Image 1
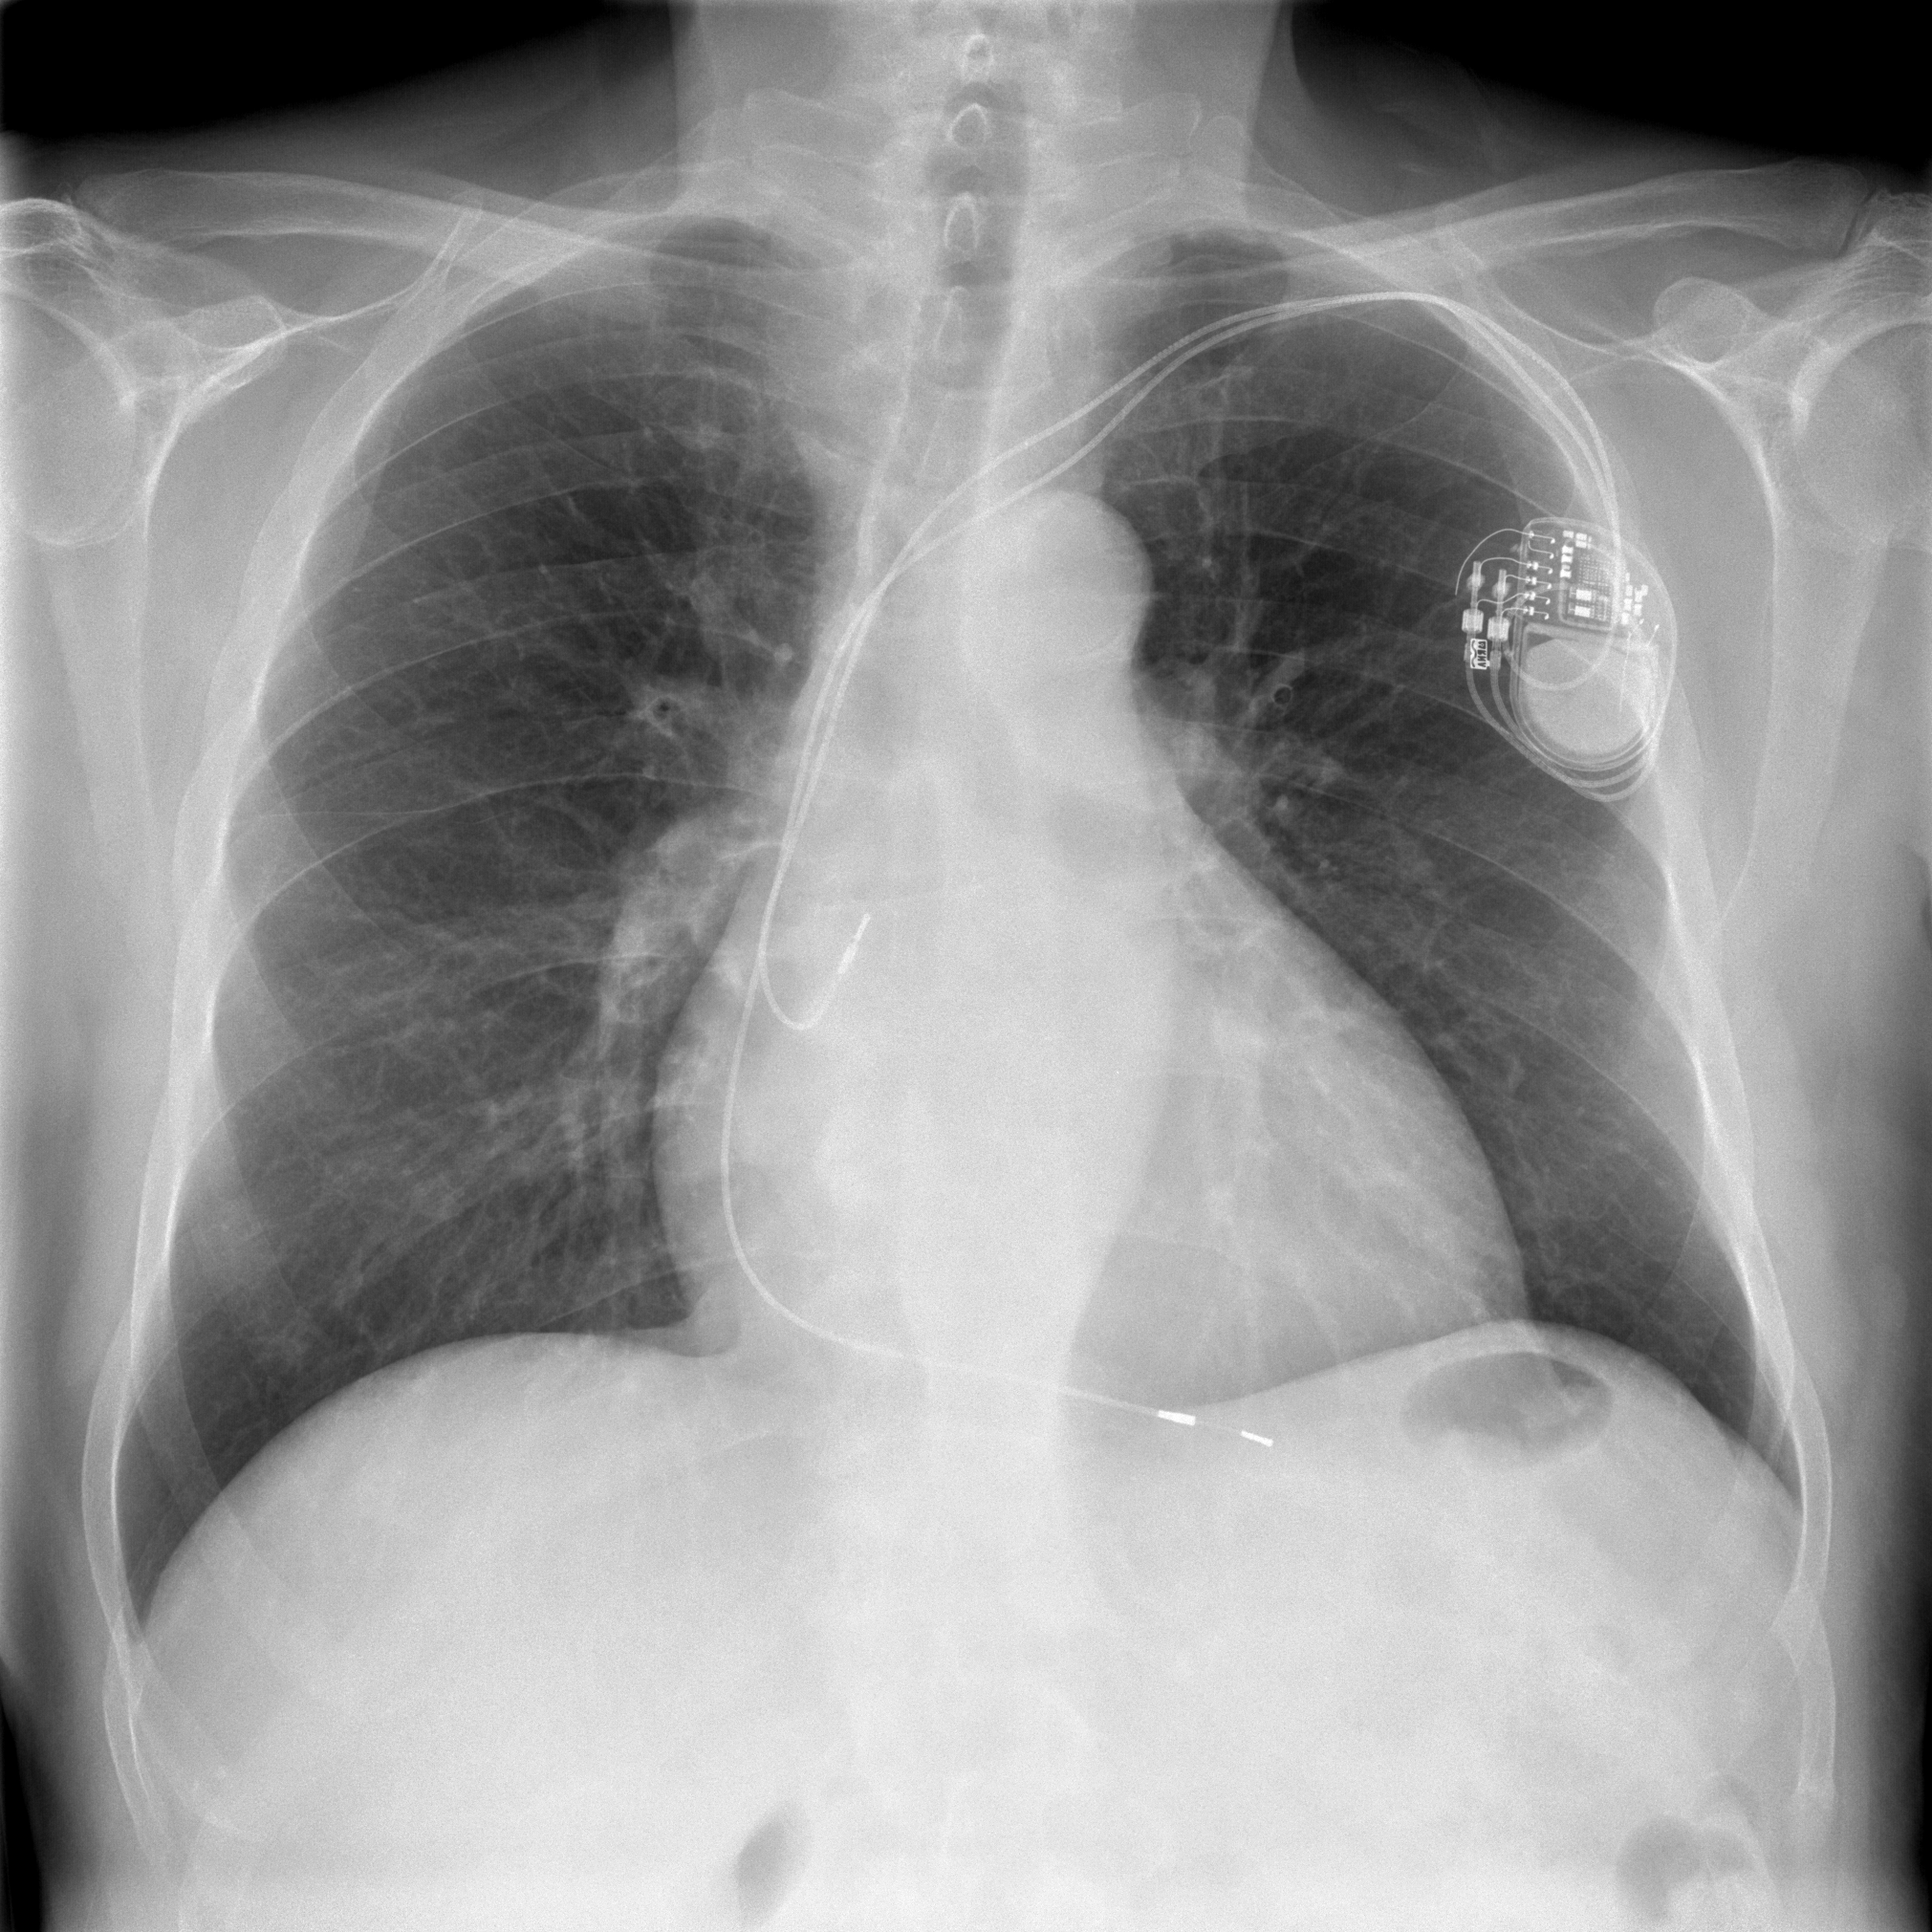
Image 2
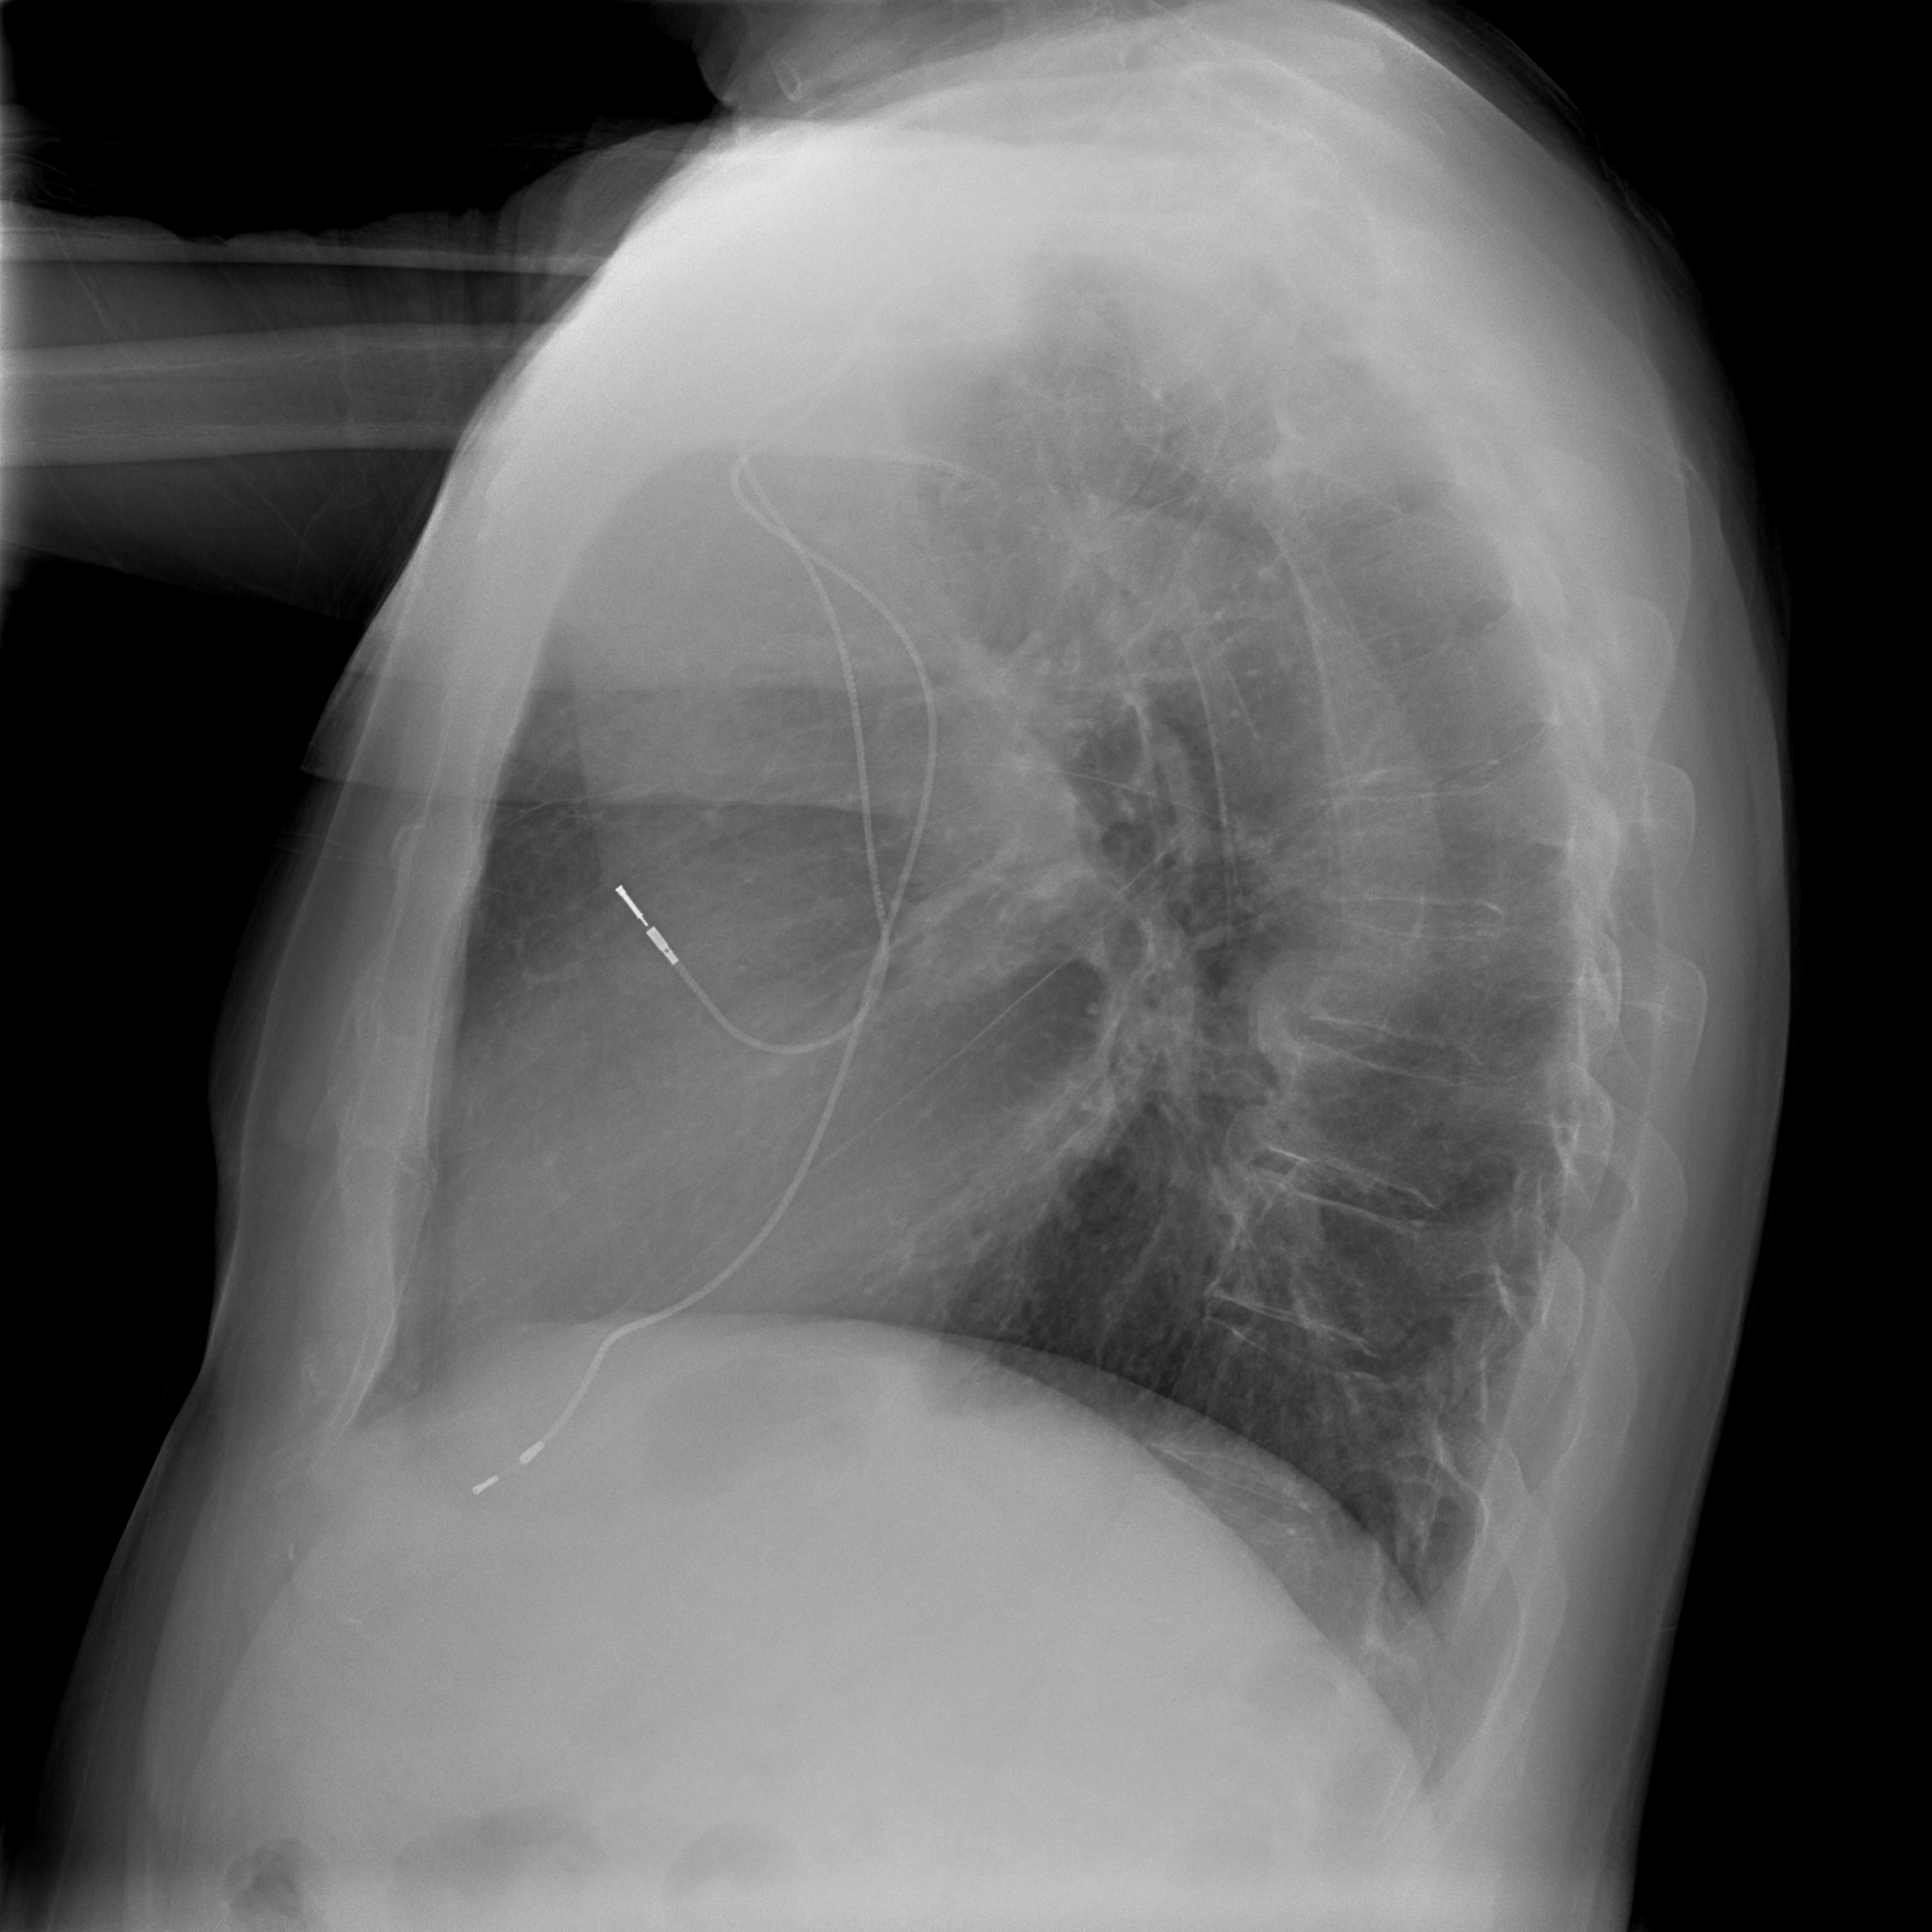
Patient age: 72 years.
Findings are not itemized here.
{"exam": "chest X-ray", "projection": "PA (Image 1), lateral (Image 2)", "sex": "male", "covid19_swab": "positive", "recorded_assessment": "abnormal finding present"}